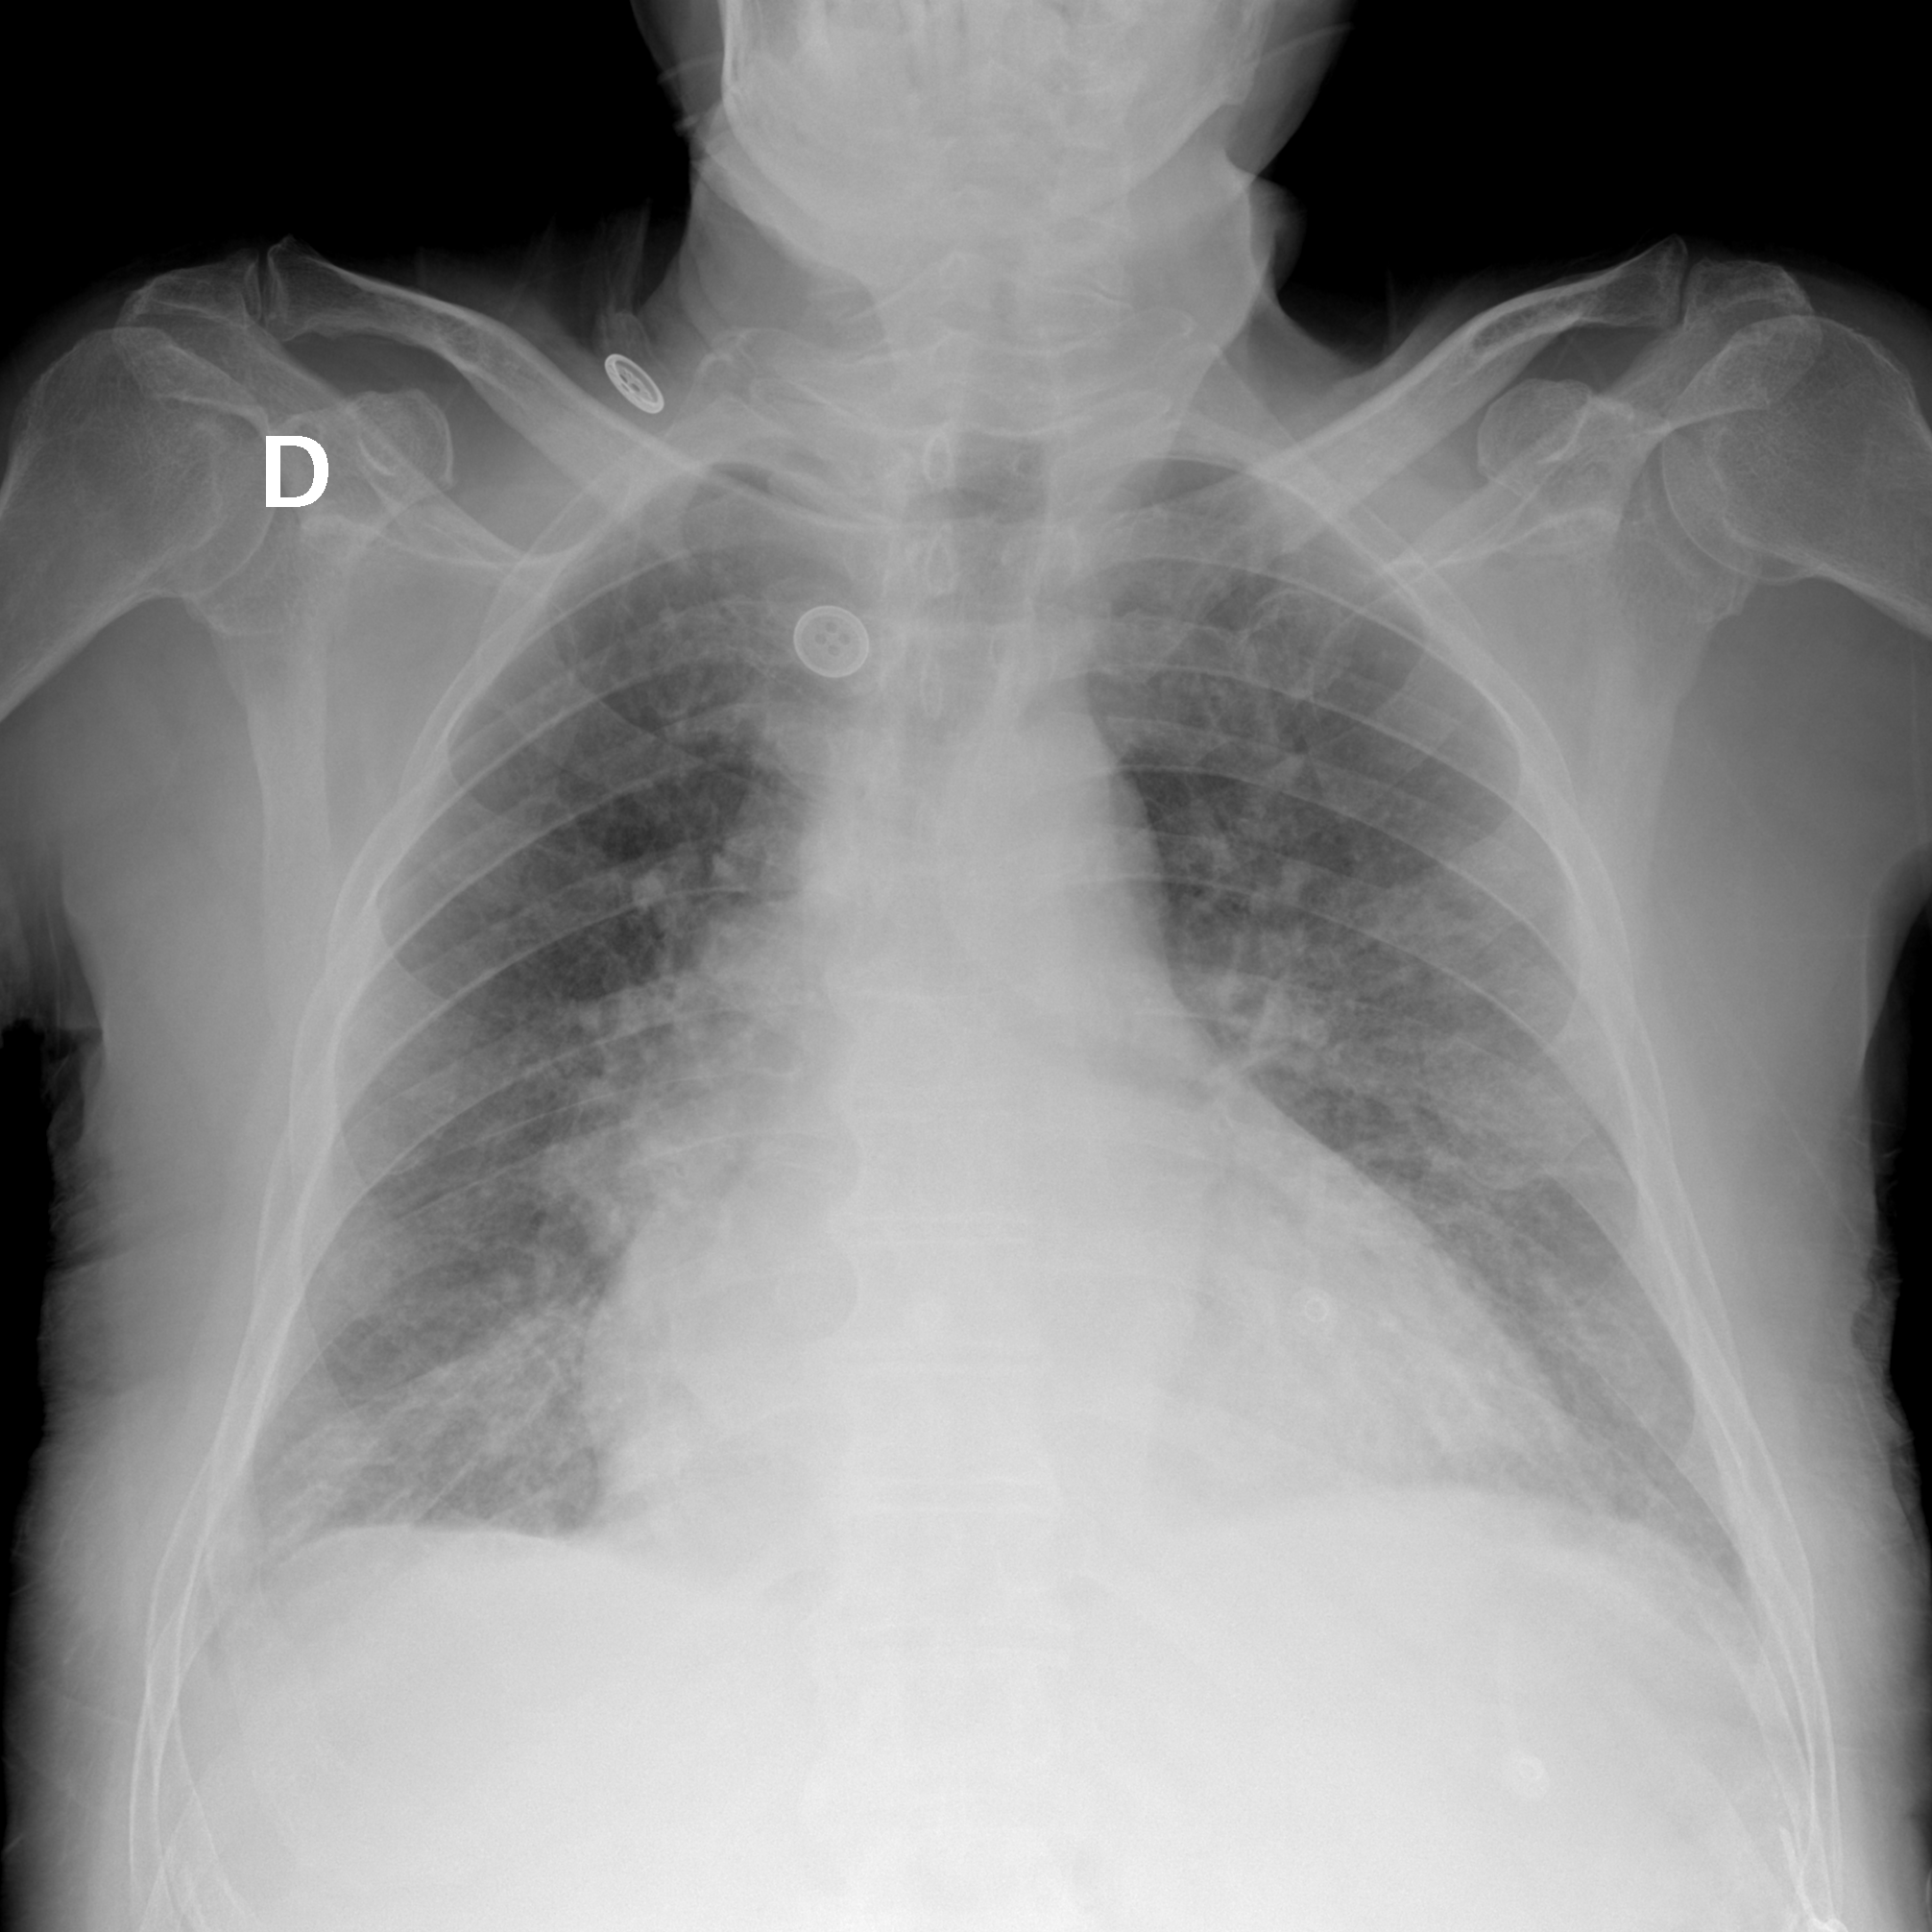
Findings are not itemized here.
Radiograph of the thorax, AP (anteroposterior) projection.
LABORATORY (SARS-CoV-2, nasopharyngeal swab):
Positive.